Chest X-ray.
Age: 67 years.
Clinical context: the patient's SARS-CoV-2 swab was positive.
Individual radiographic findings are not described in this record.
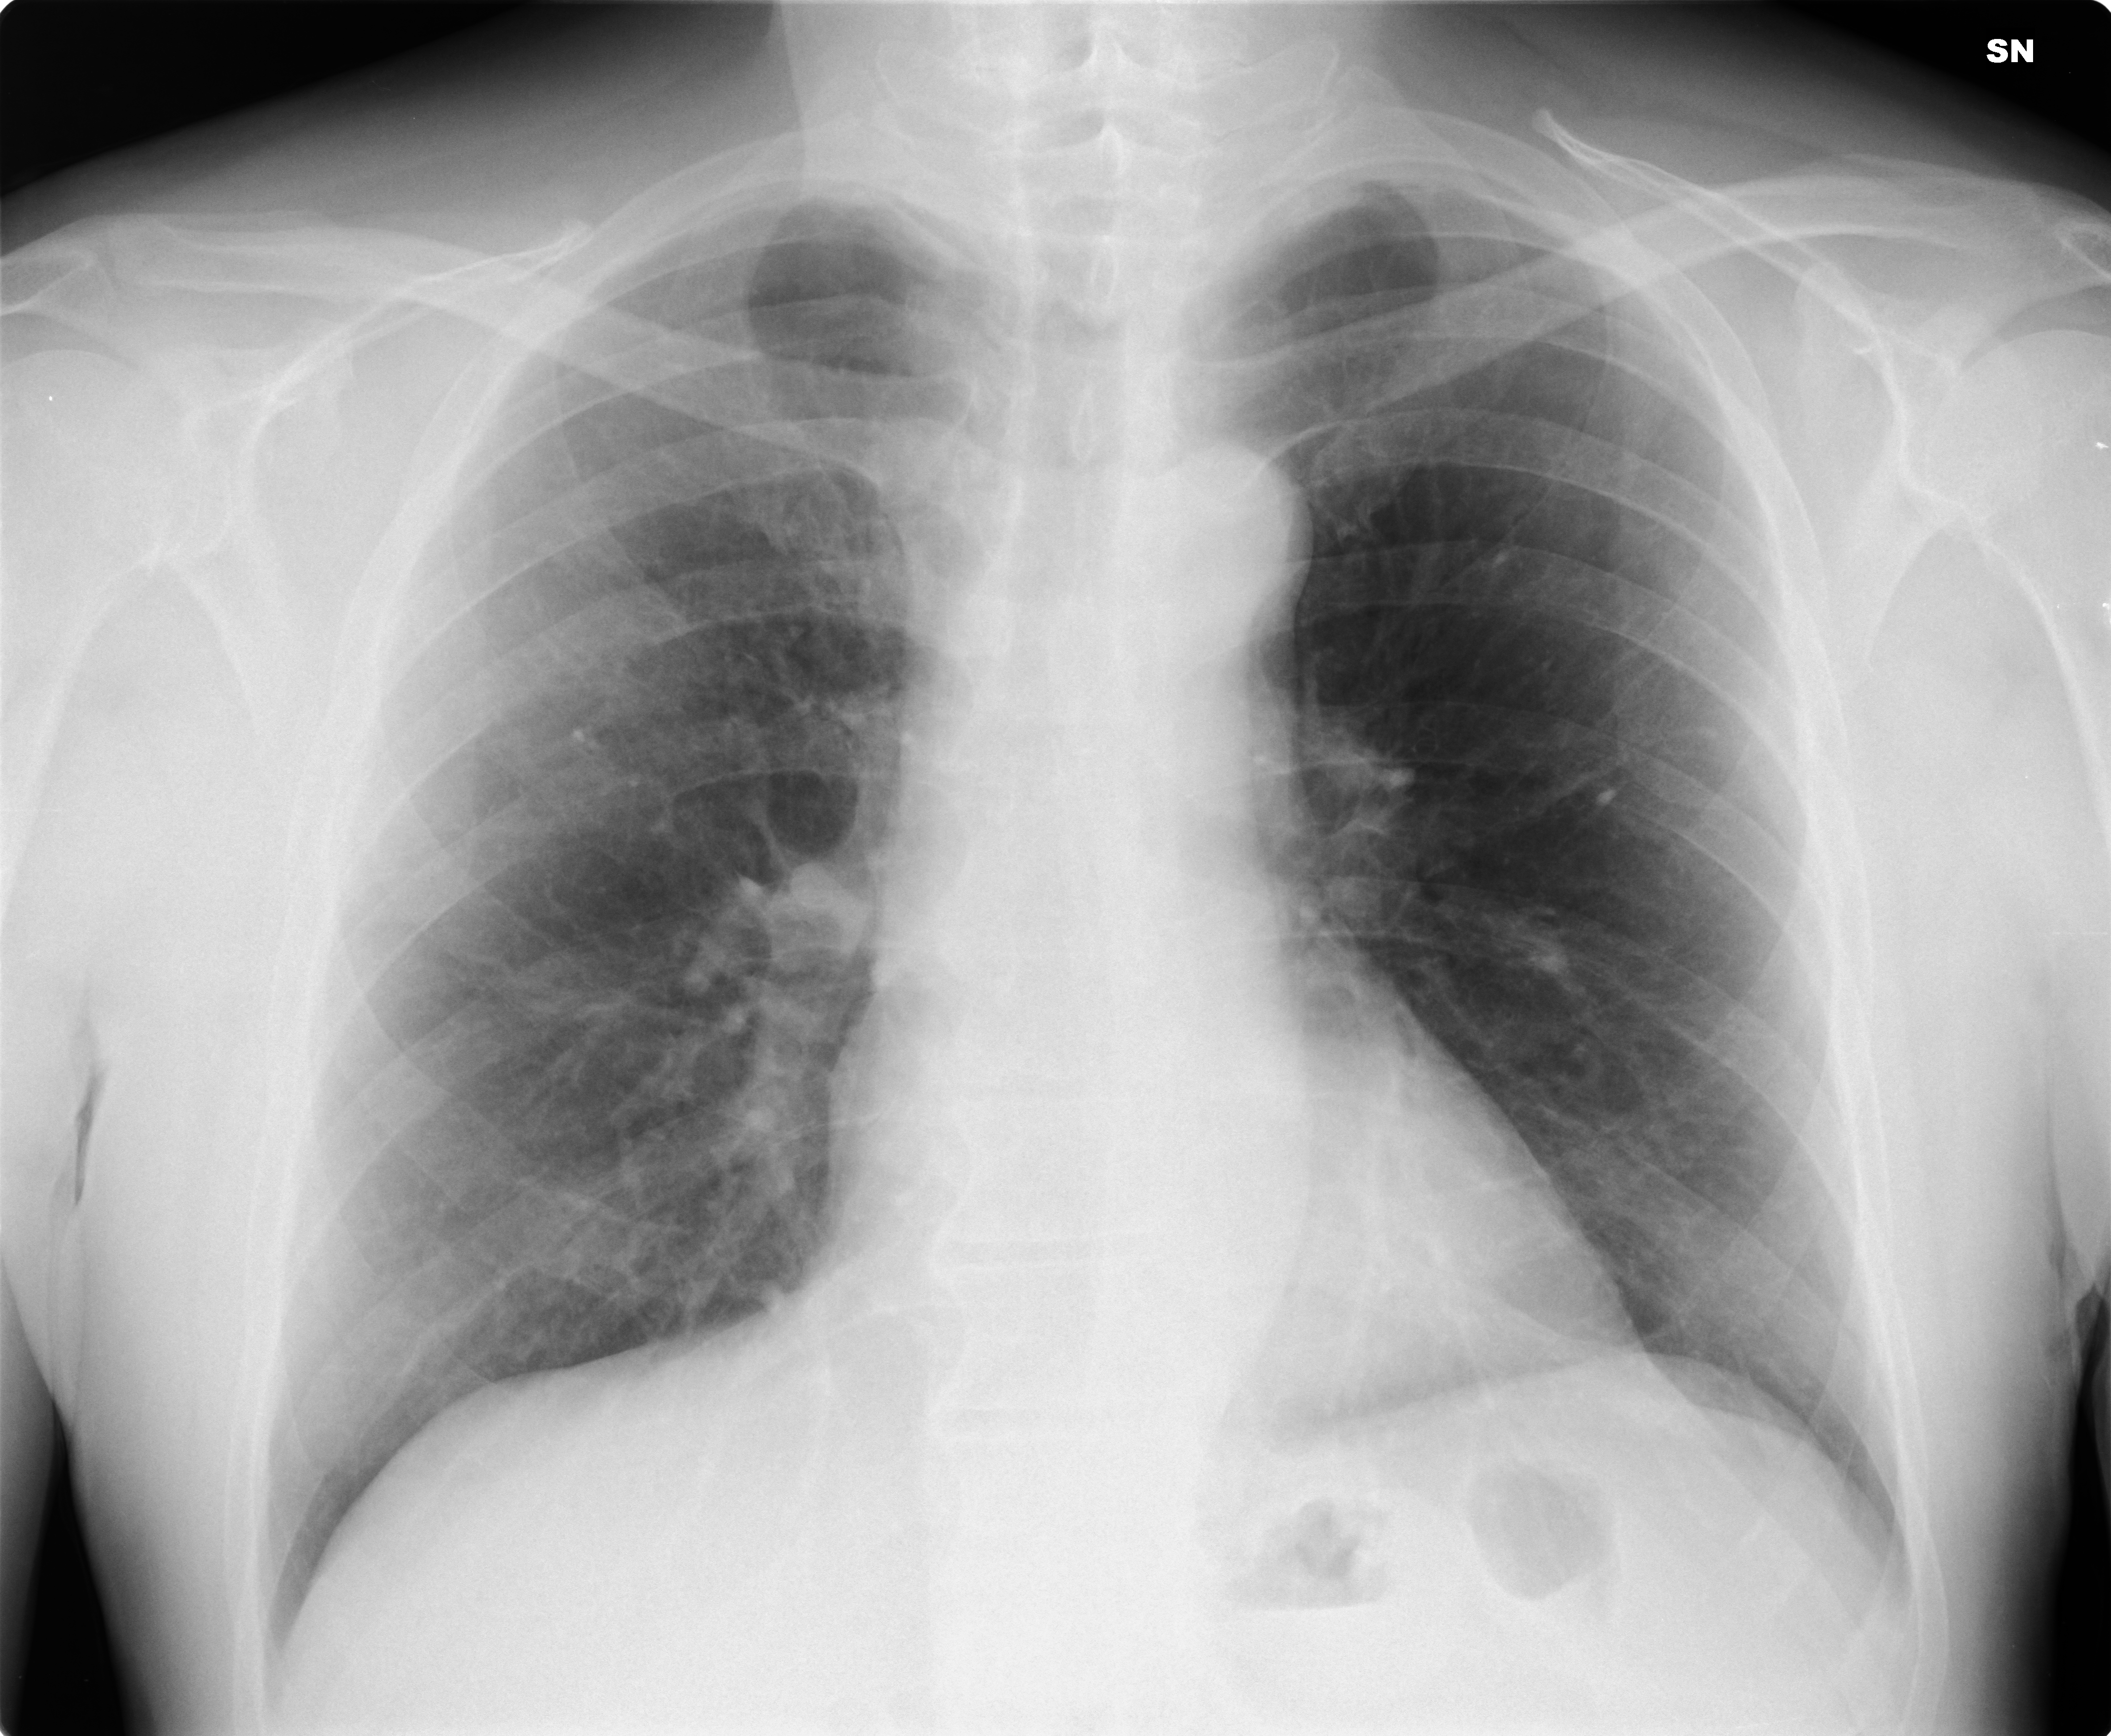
{"patient_sex": "male", "radiologist_label": "no apparent lung pathology"}